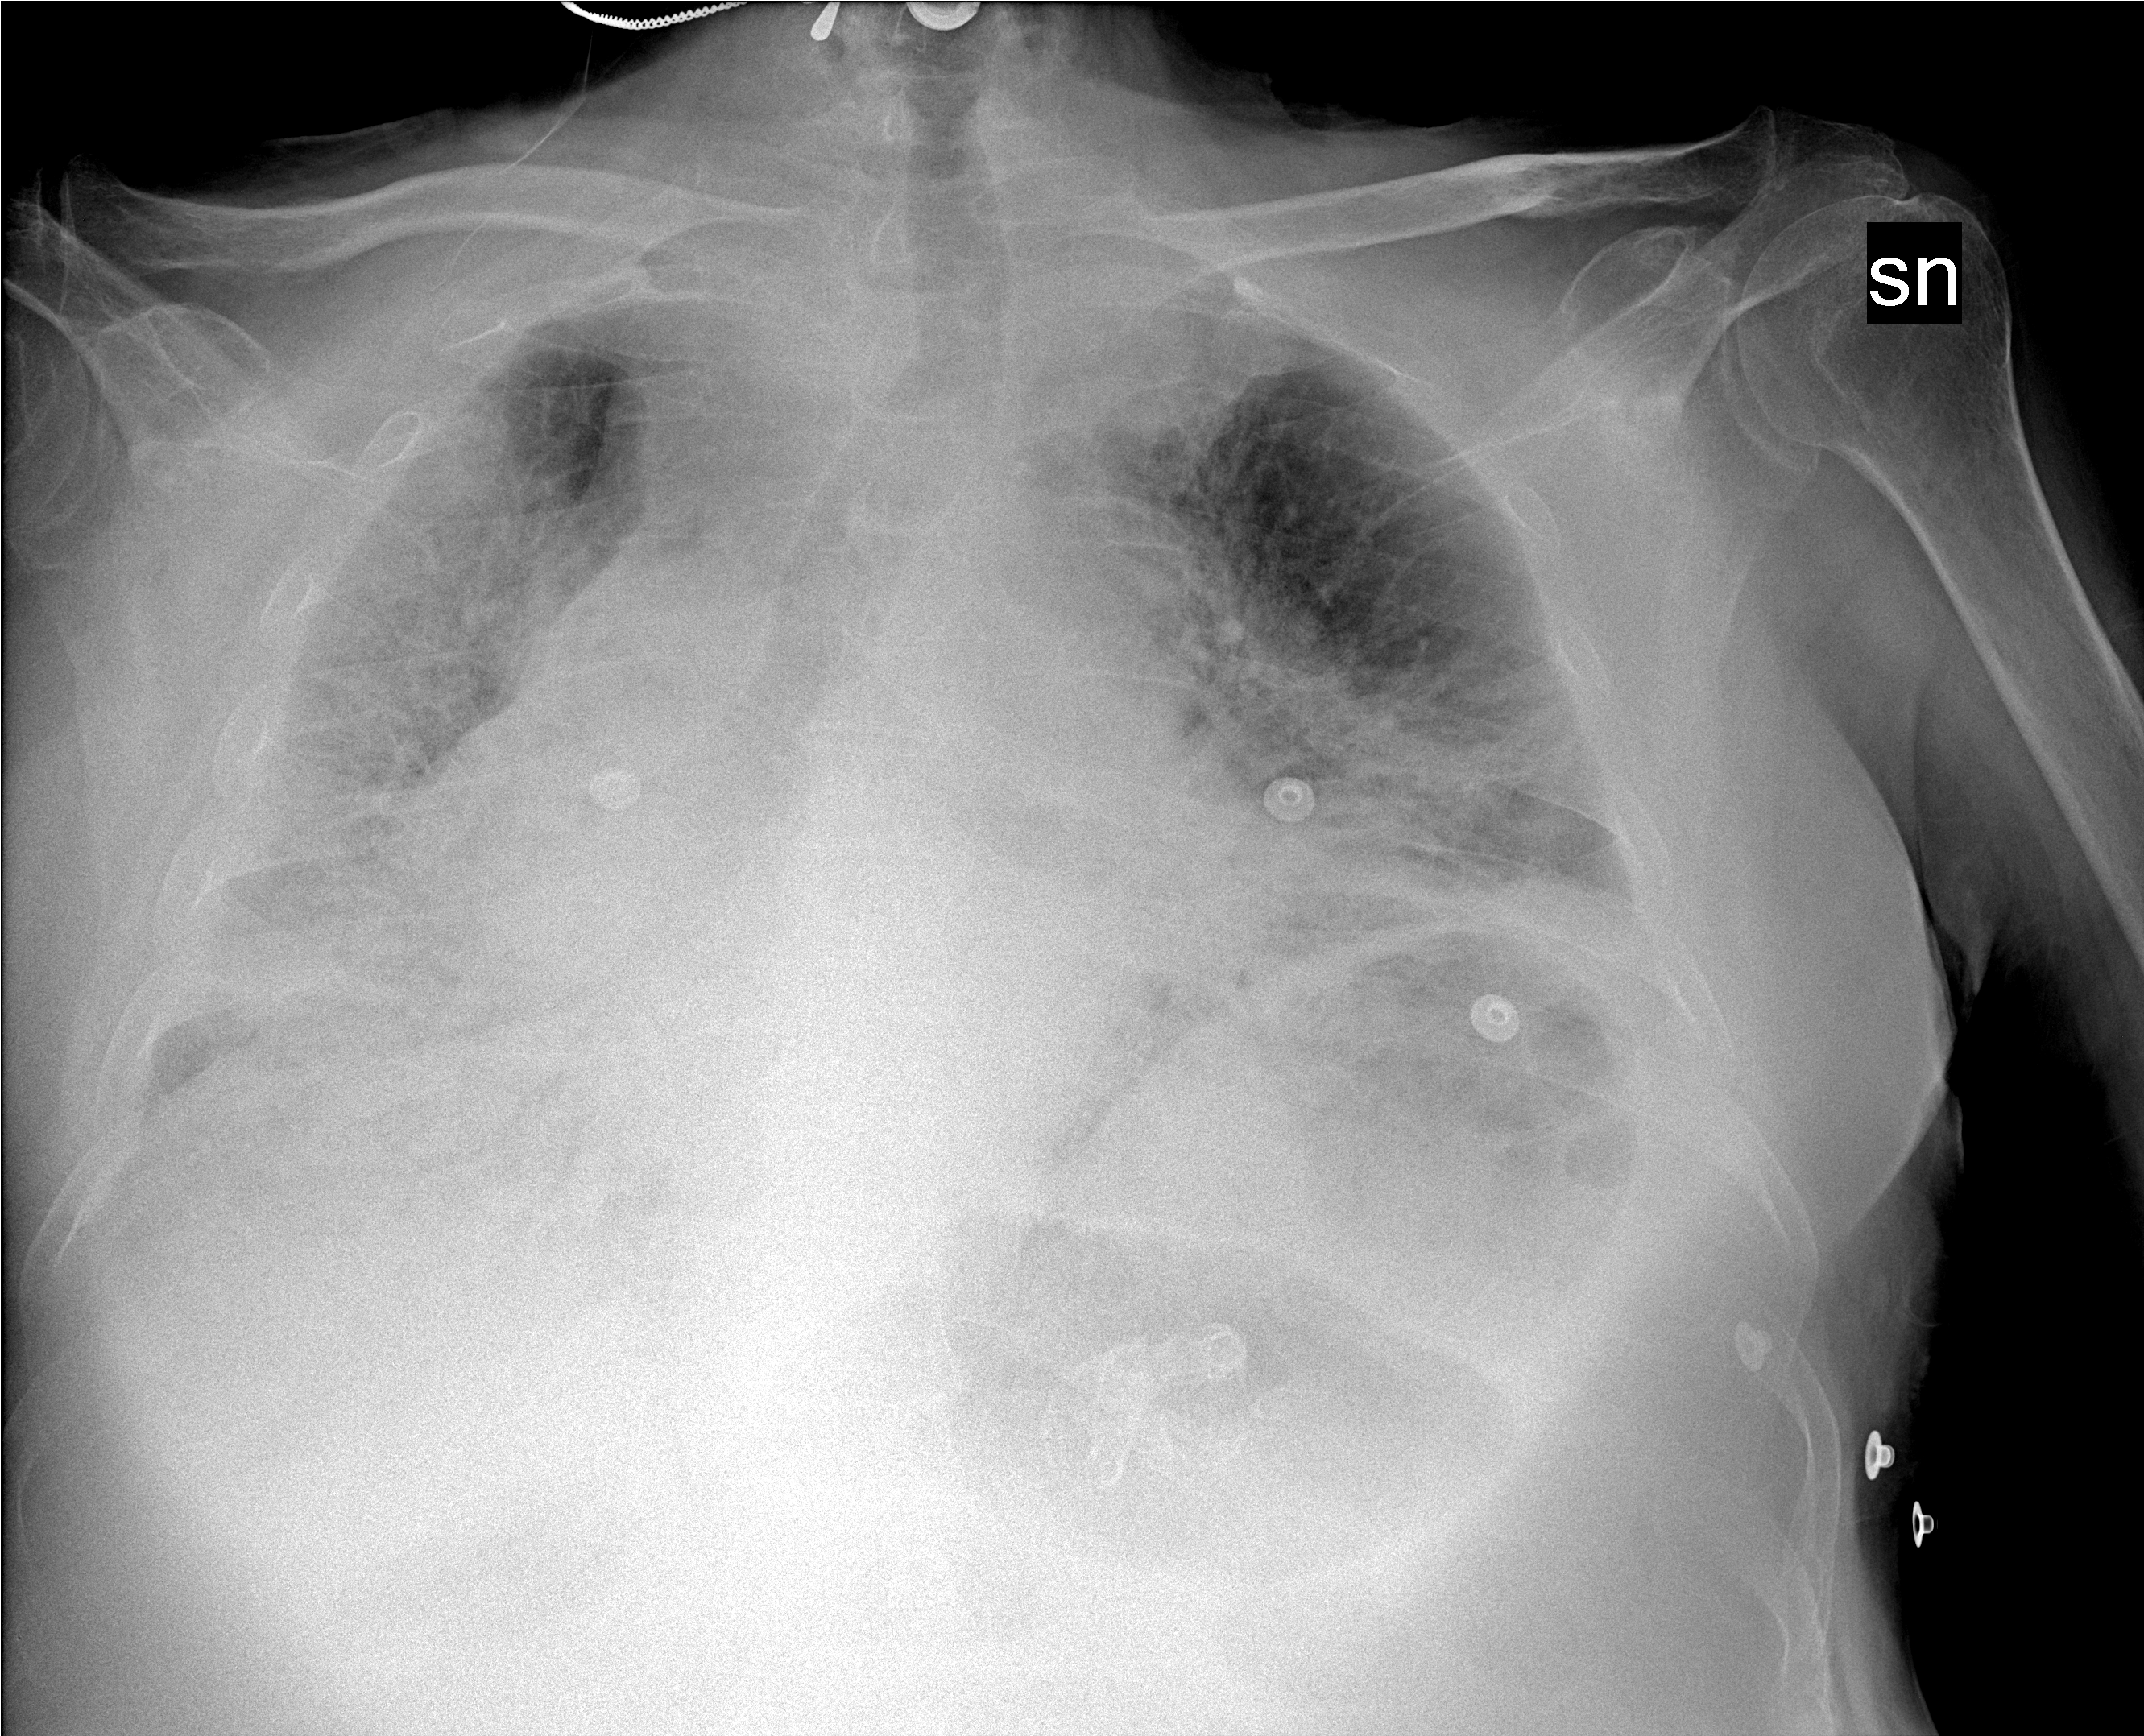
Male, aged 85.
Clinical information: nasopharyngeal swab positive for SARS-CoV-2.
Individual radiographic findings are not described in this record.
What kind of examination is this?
Radiograph of the thorax, anteroposterior (AP) projection.
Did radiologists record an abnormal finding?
Yes. Radiologists recorded an abnormal finding.